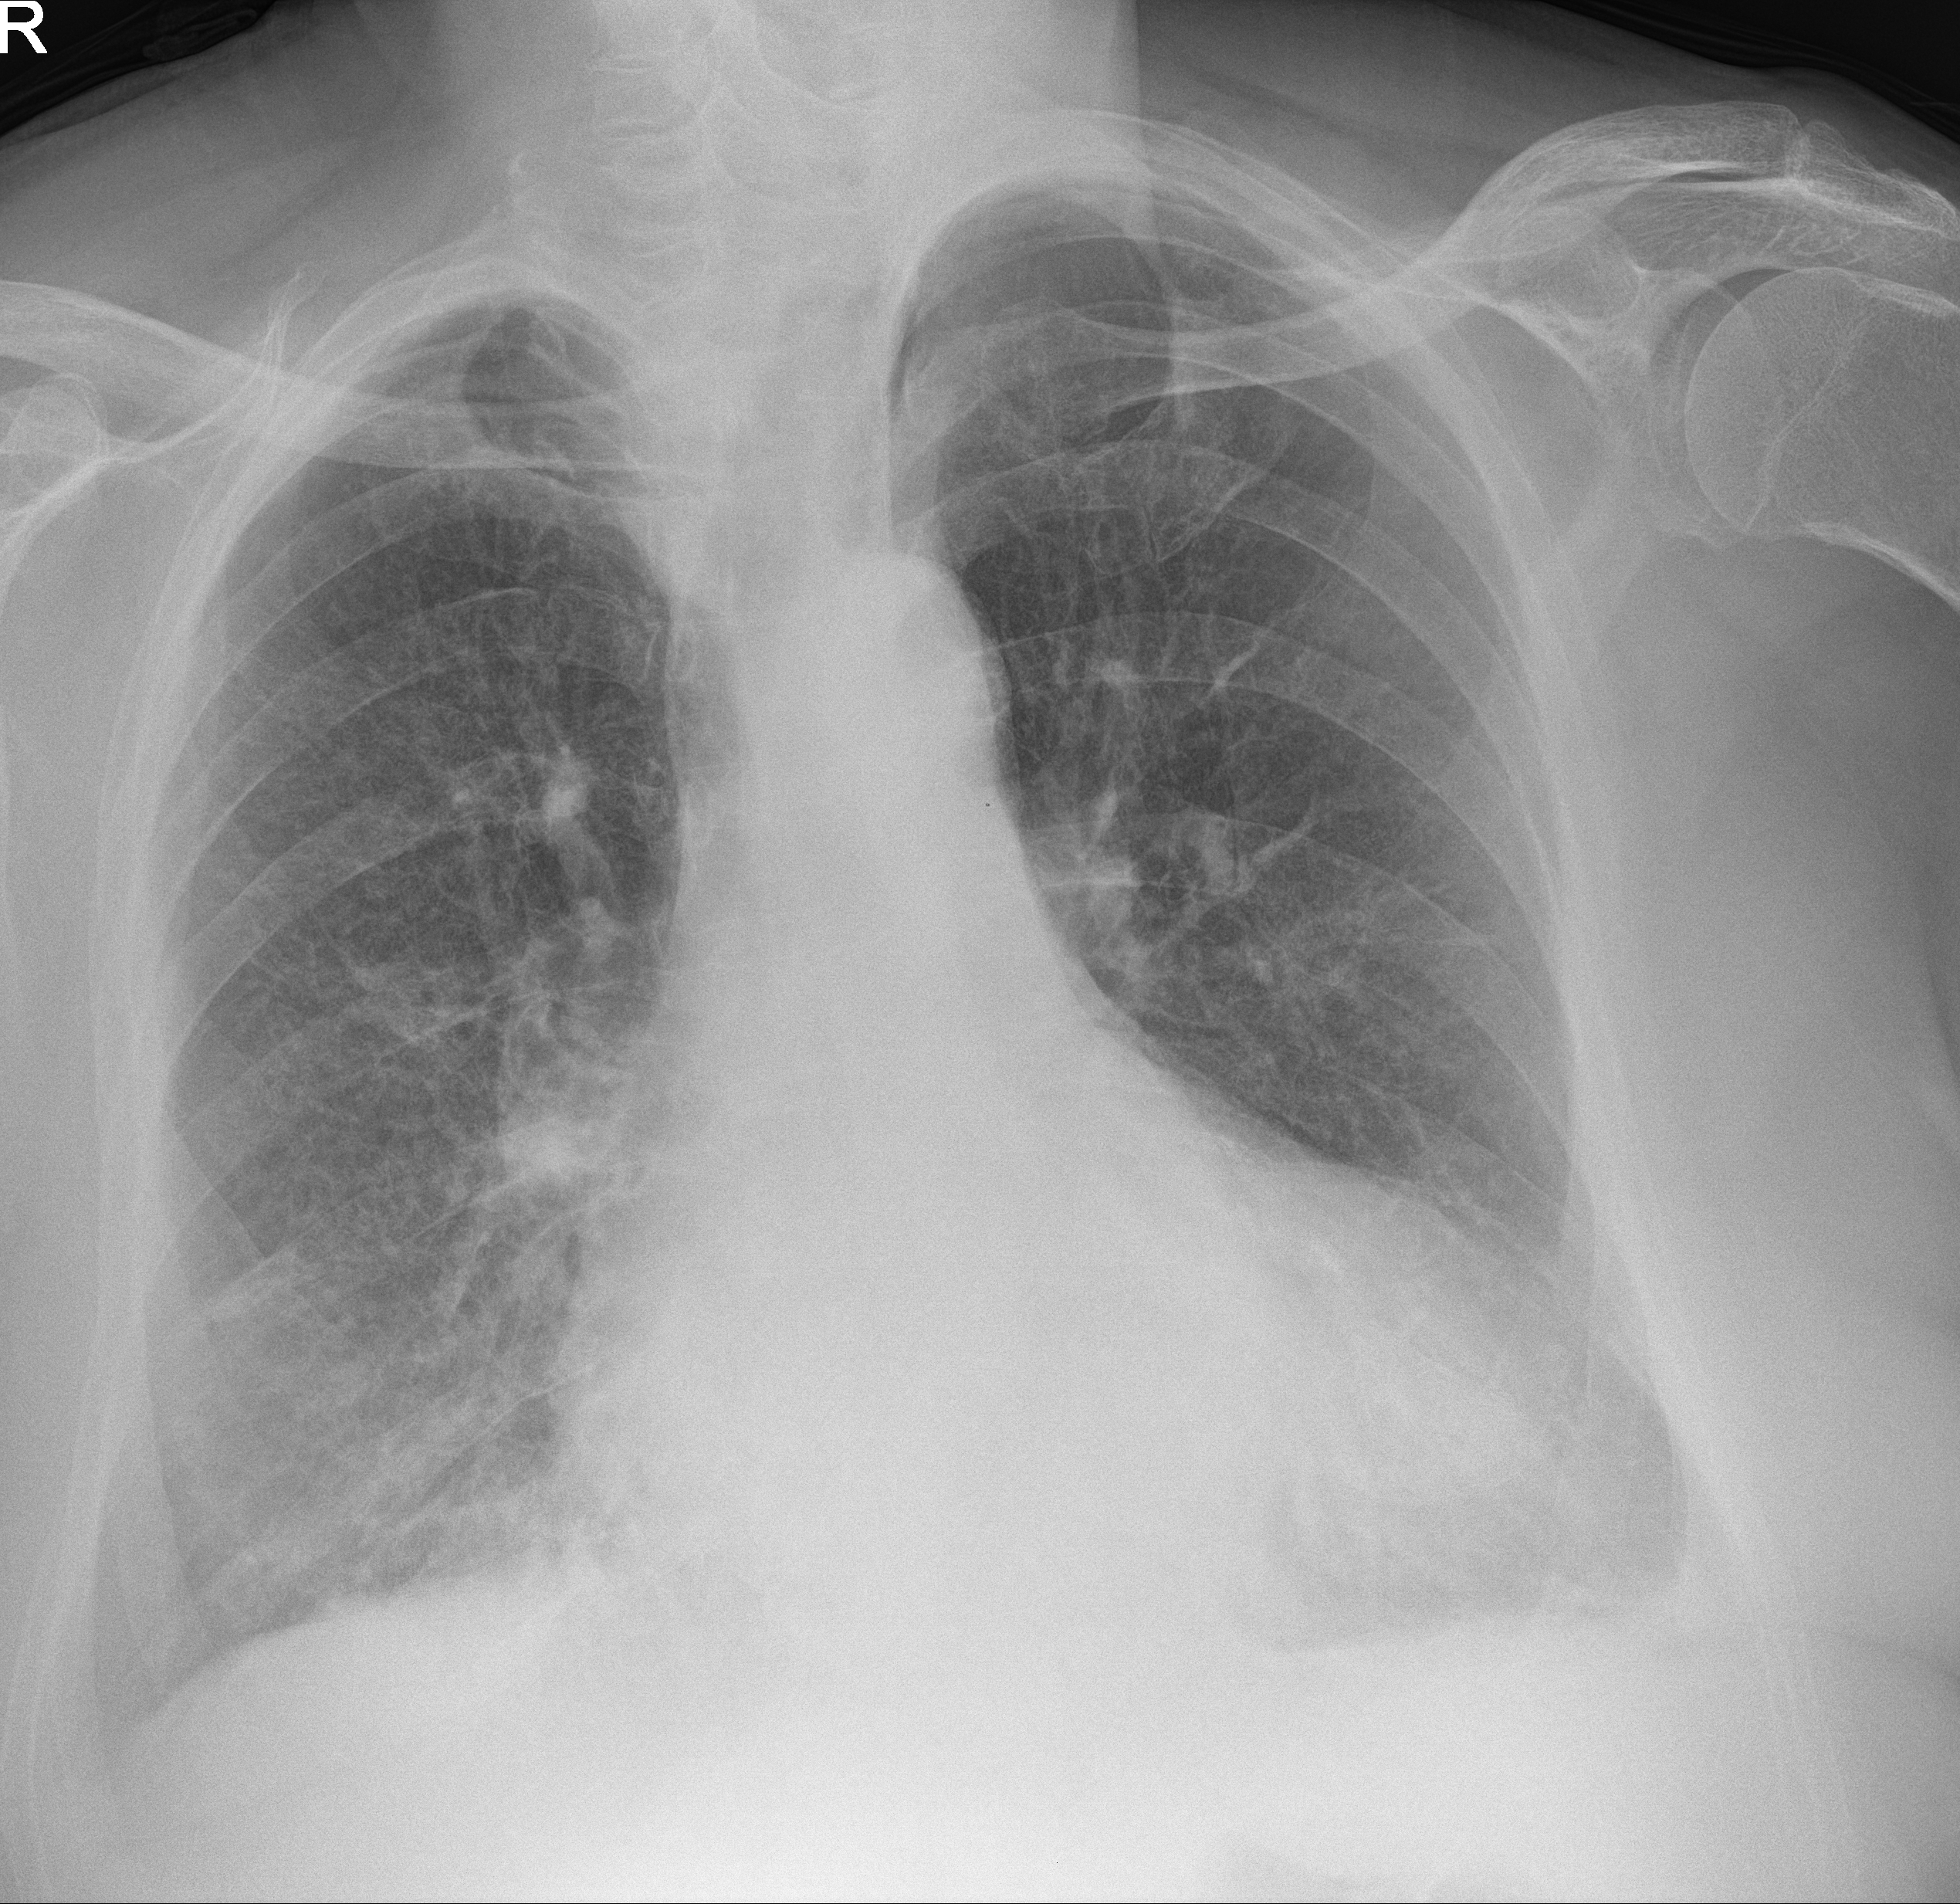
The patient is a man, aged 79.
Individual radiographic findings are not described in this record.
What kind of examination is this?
Examination: chest radiograph.
The nasopharyngeal swab was positive for SARS-CoV-2.